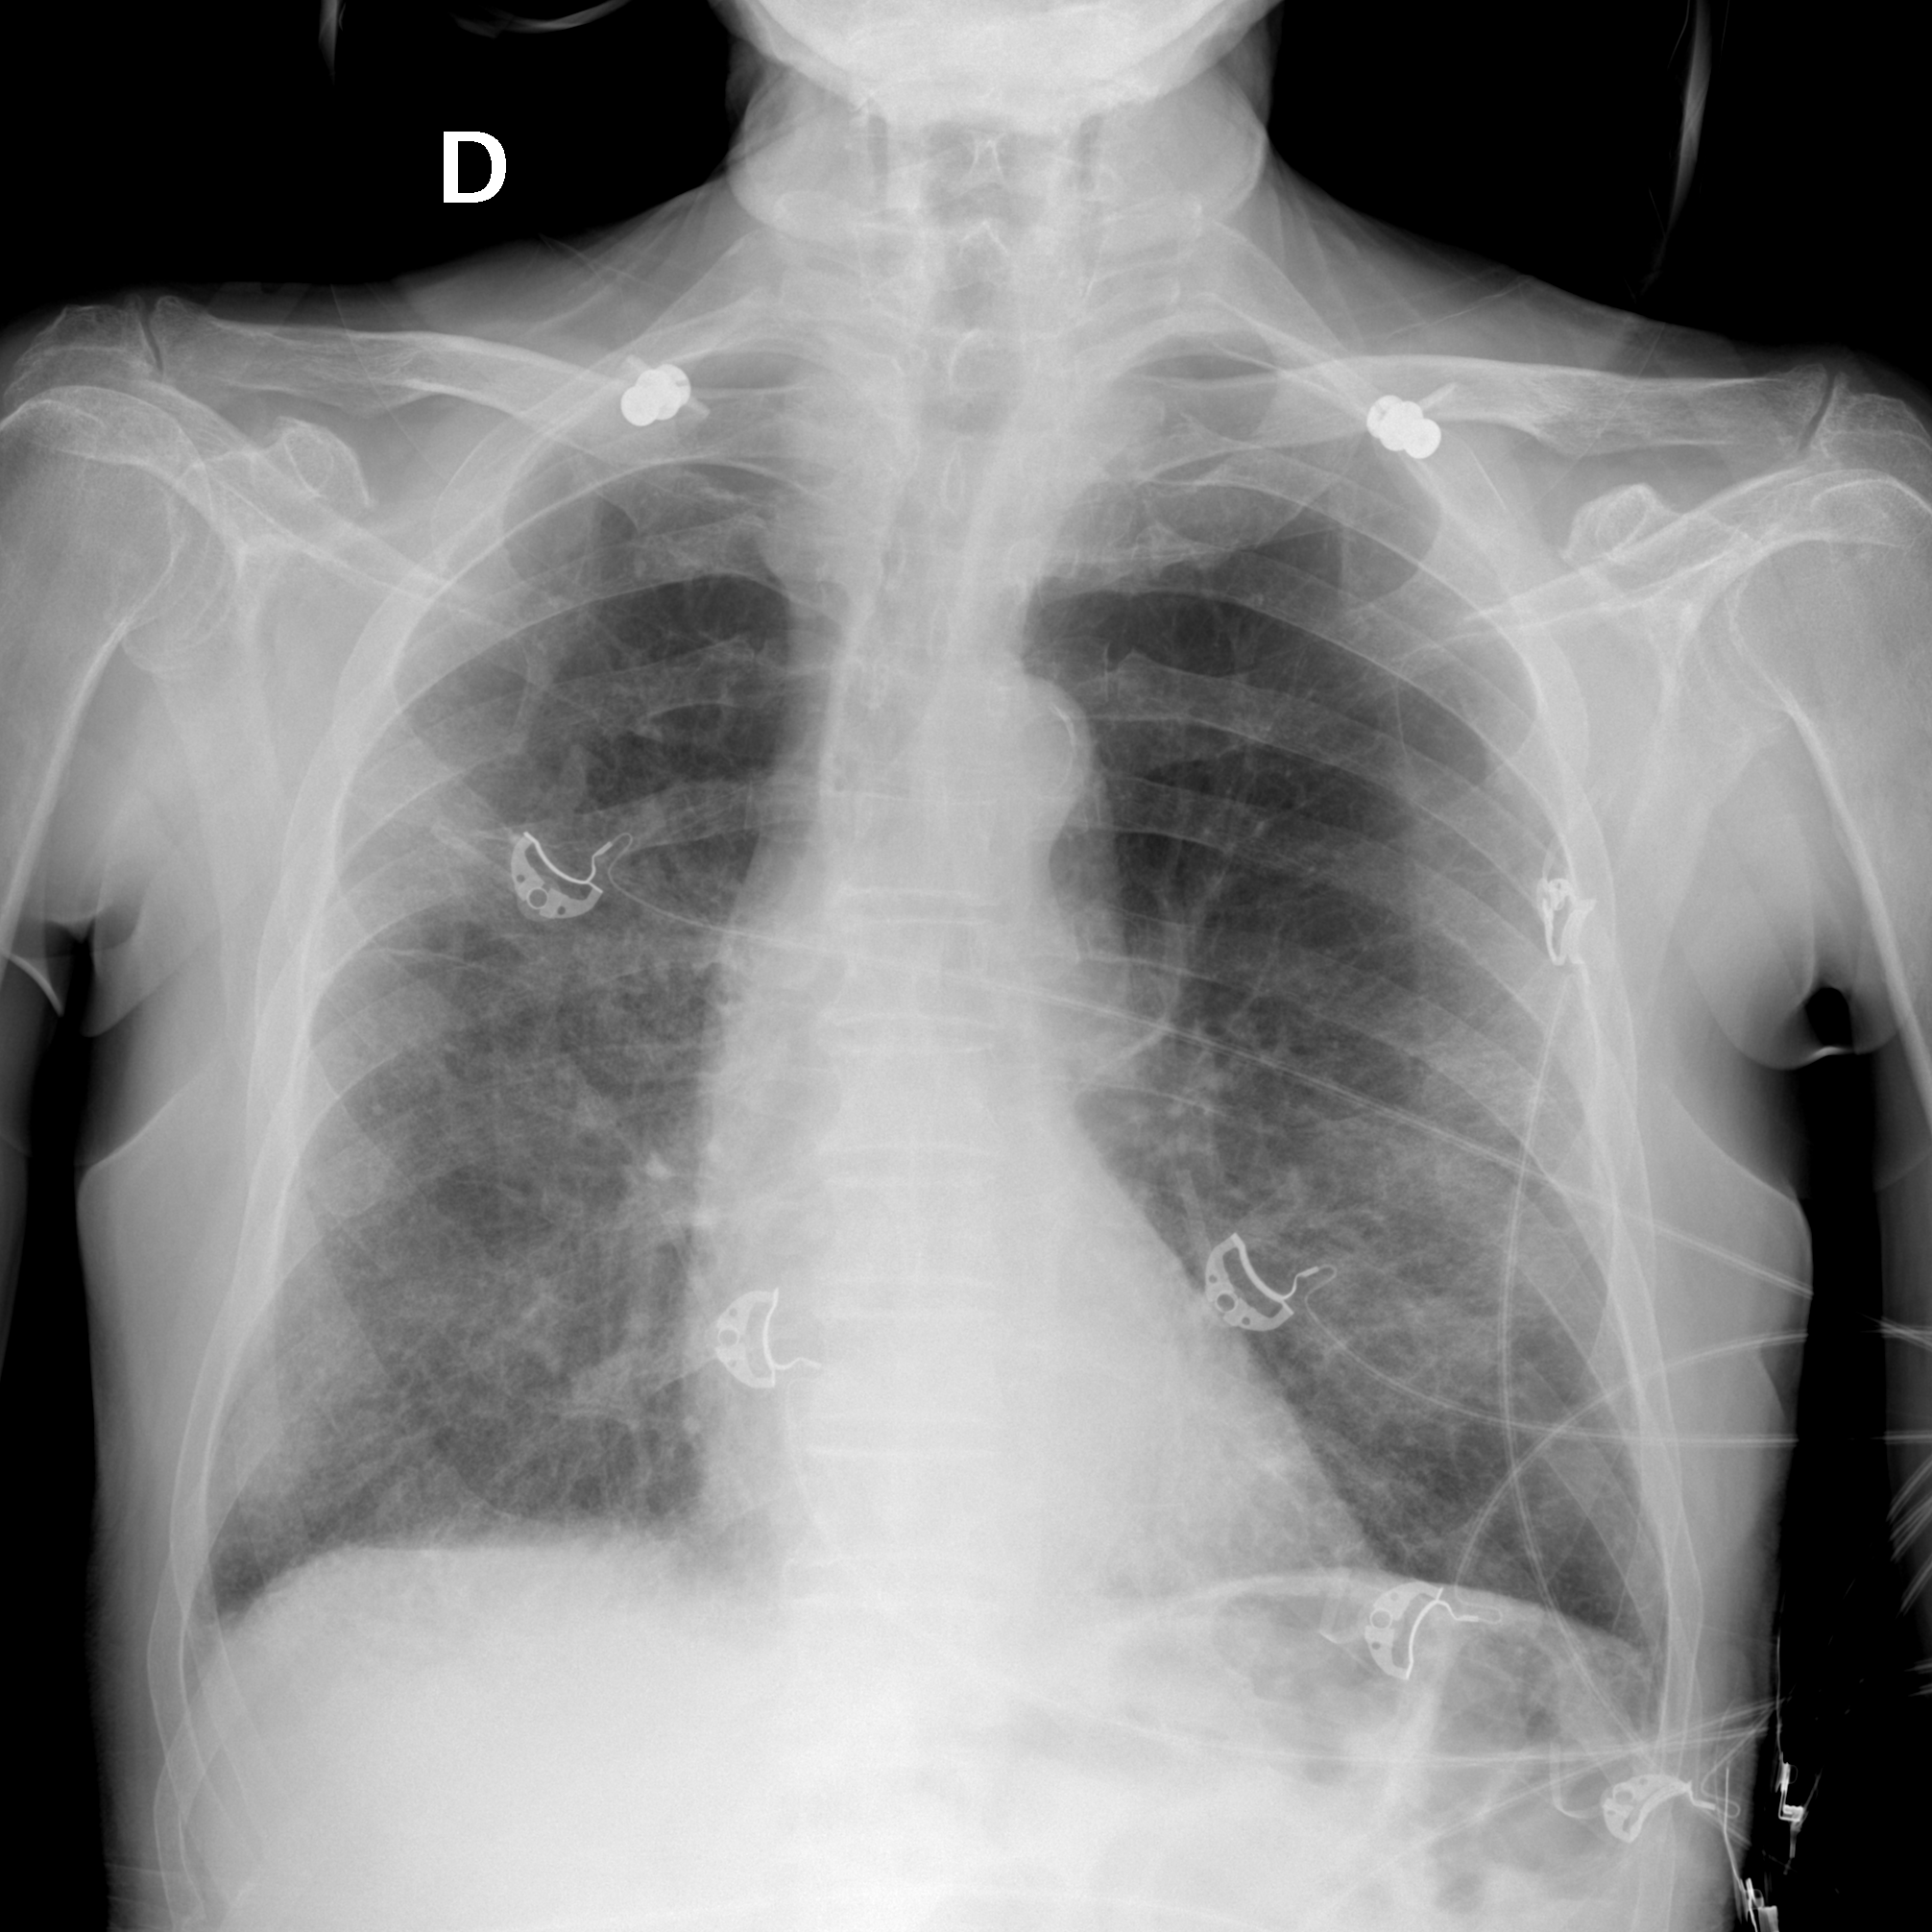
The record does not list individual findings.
Chest radiograph, AP view.
Laboratory testing of a nasopharyngeal swab was positive for SARS-CoV-2.